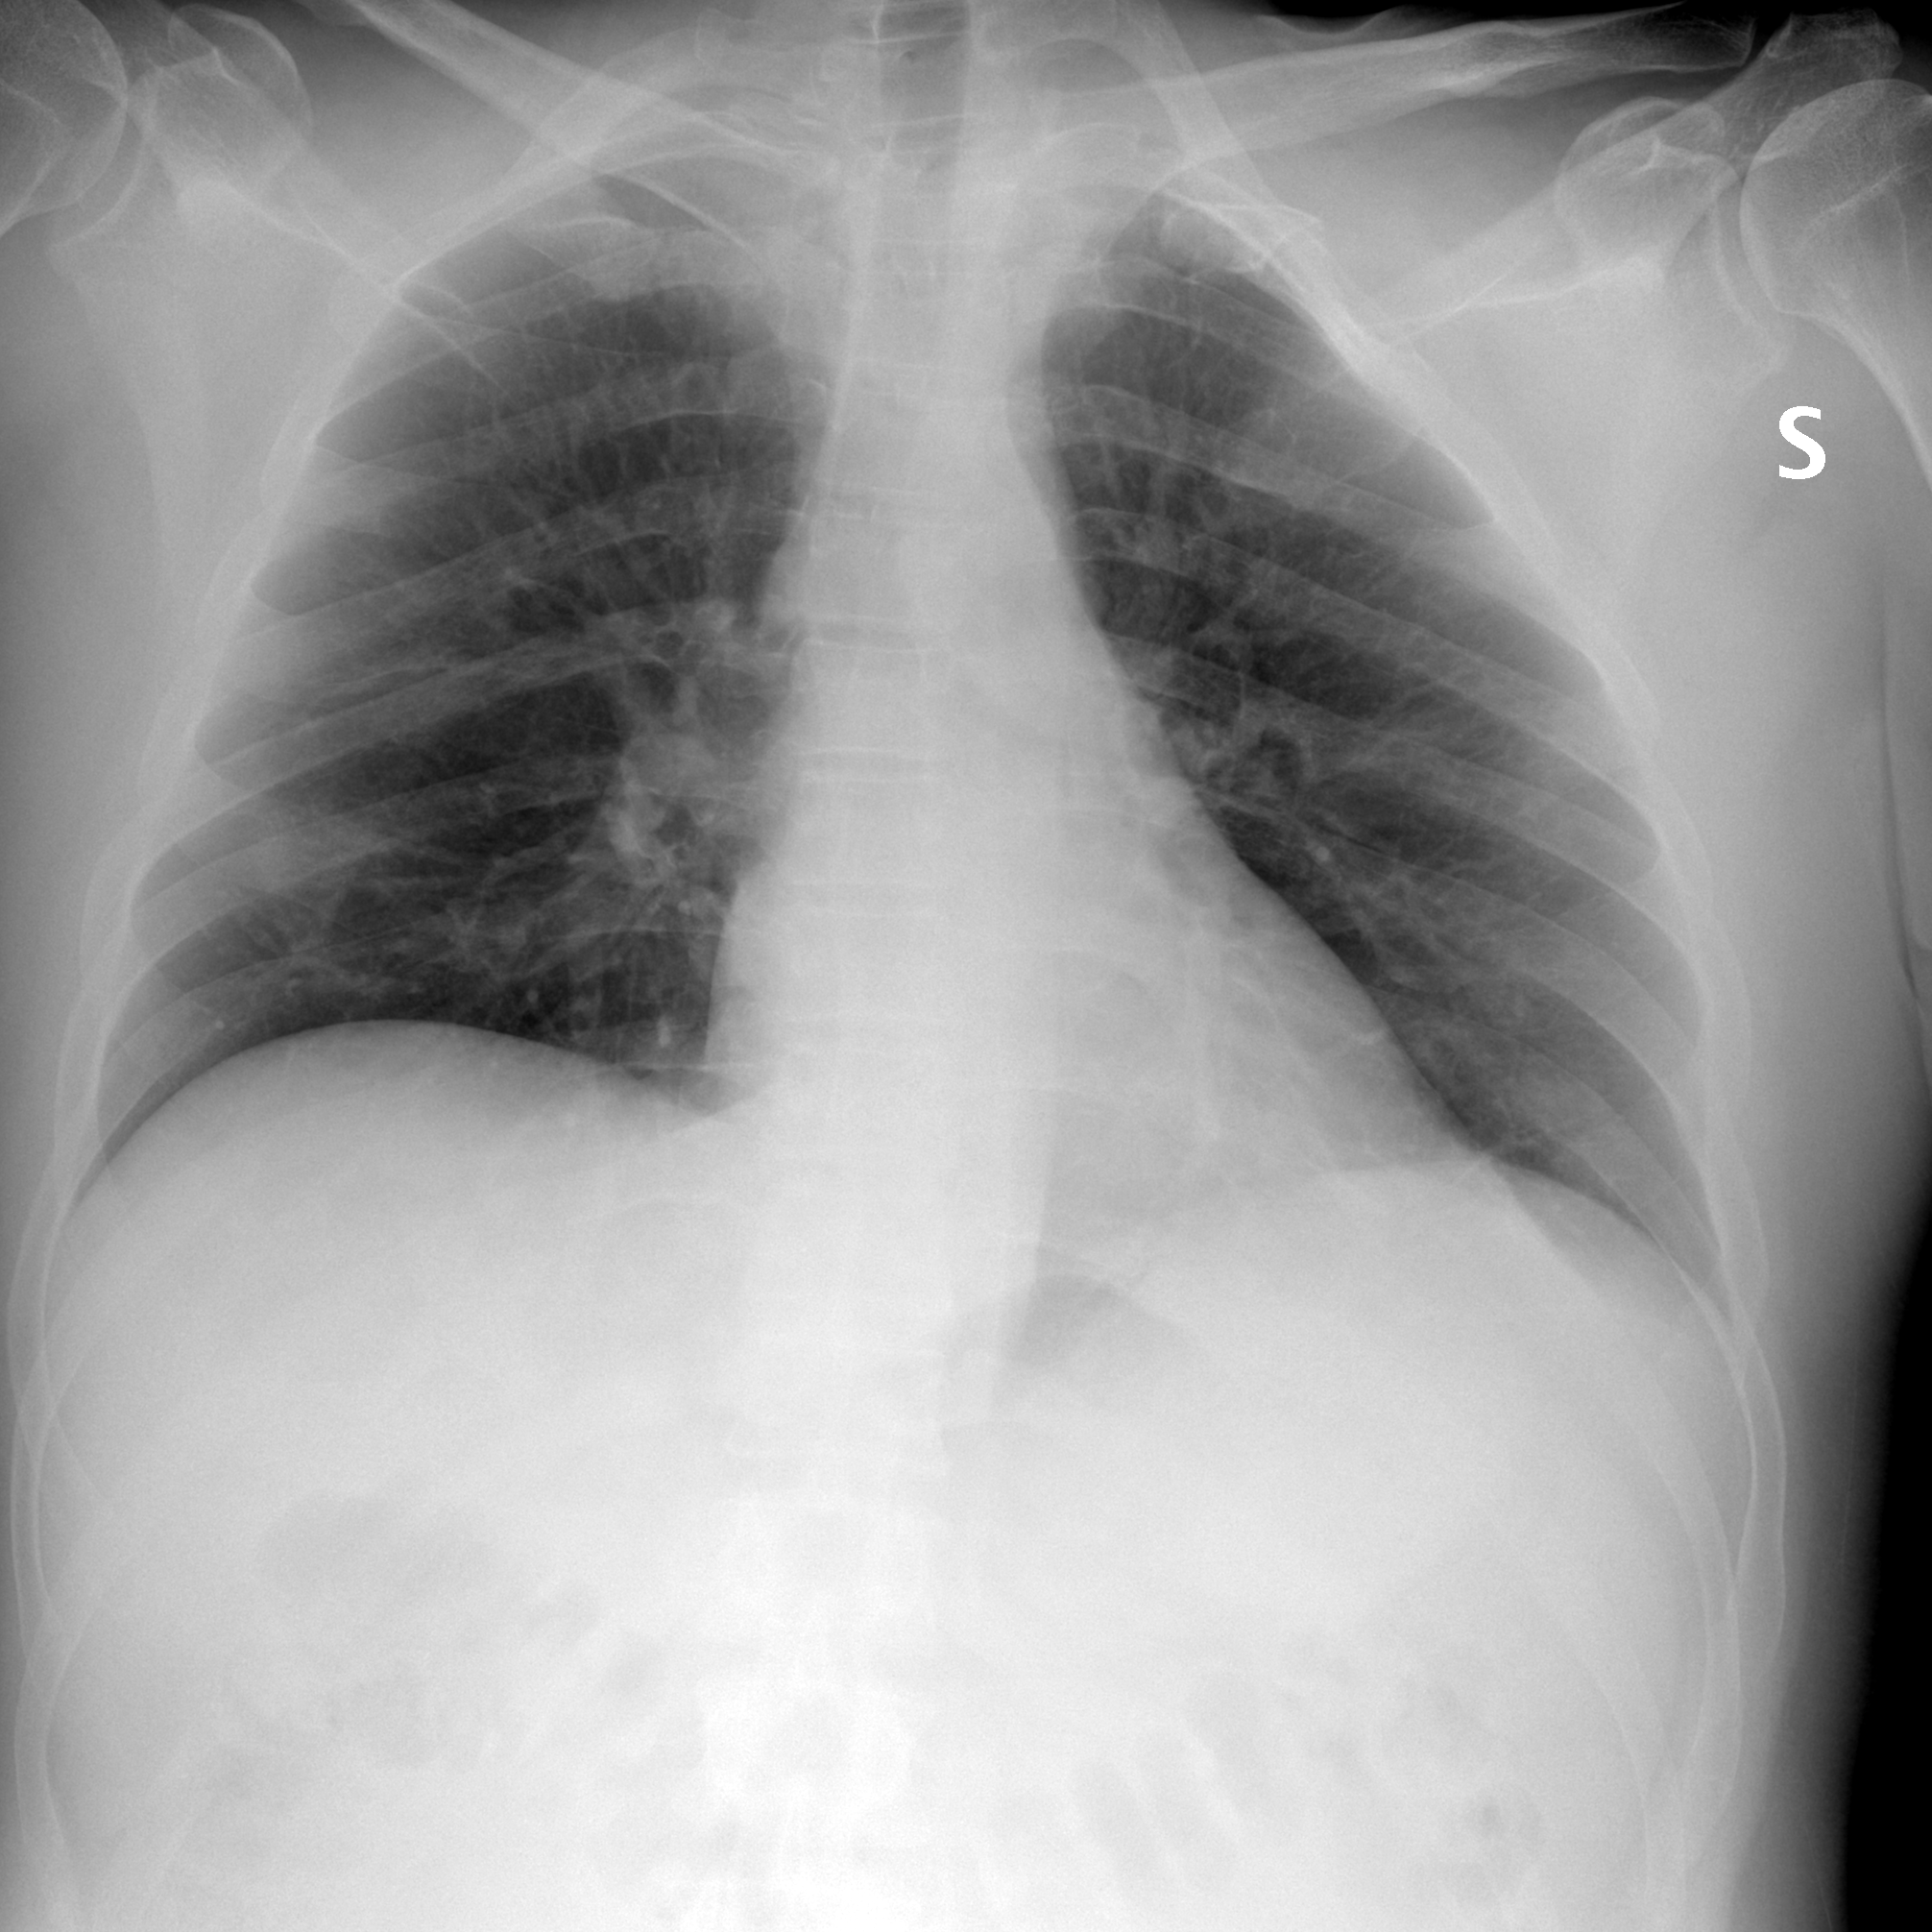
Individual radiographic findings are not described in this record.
CXR, AP (anteroposterior).
The nasopharyngeal swab was positive for SARS-CoV-2.